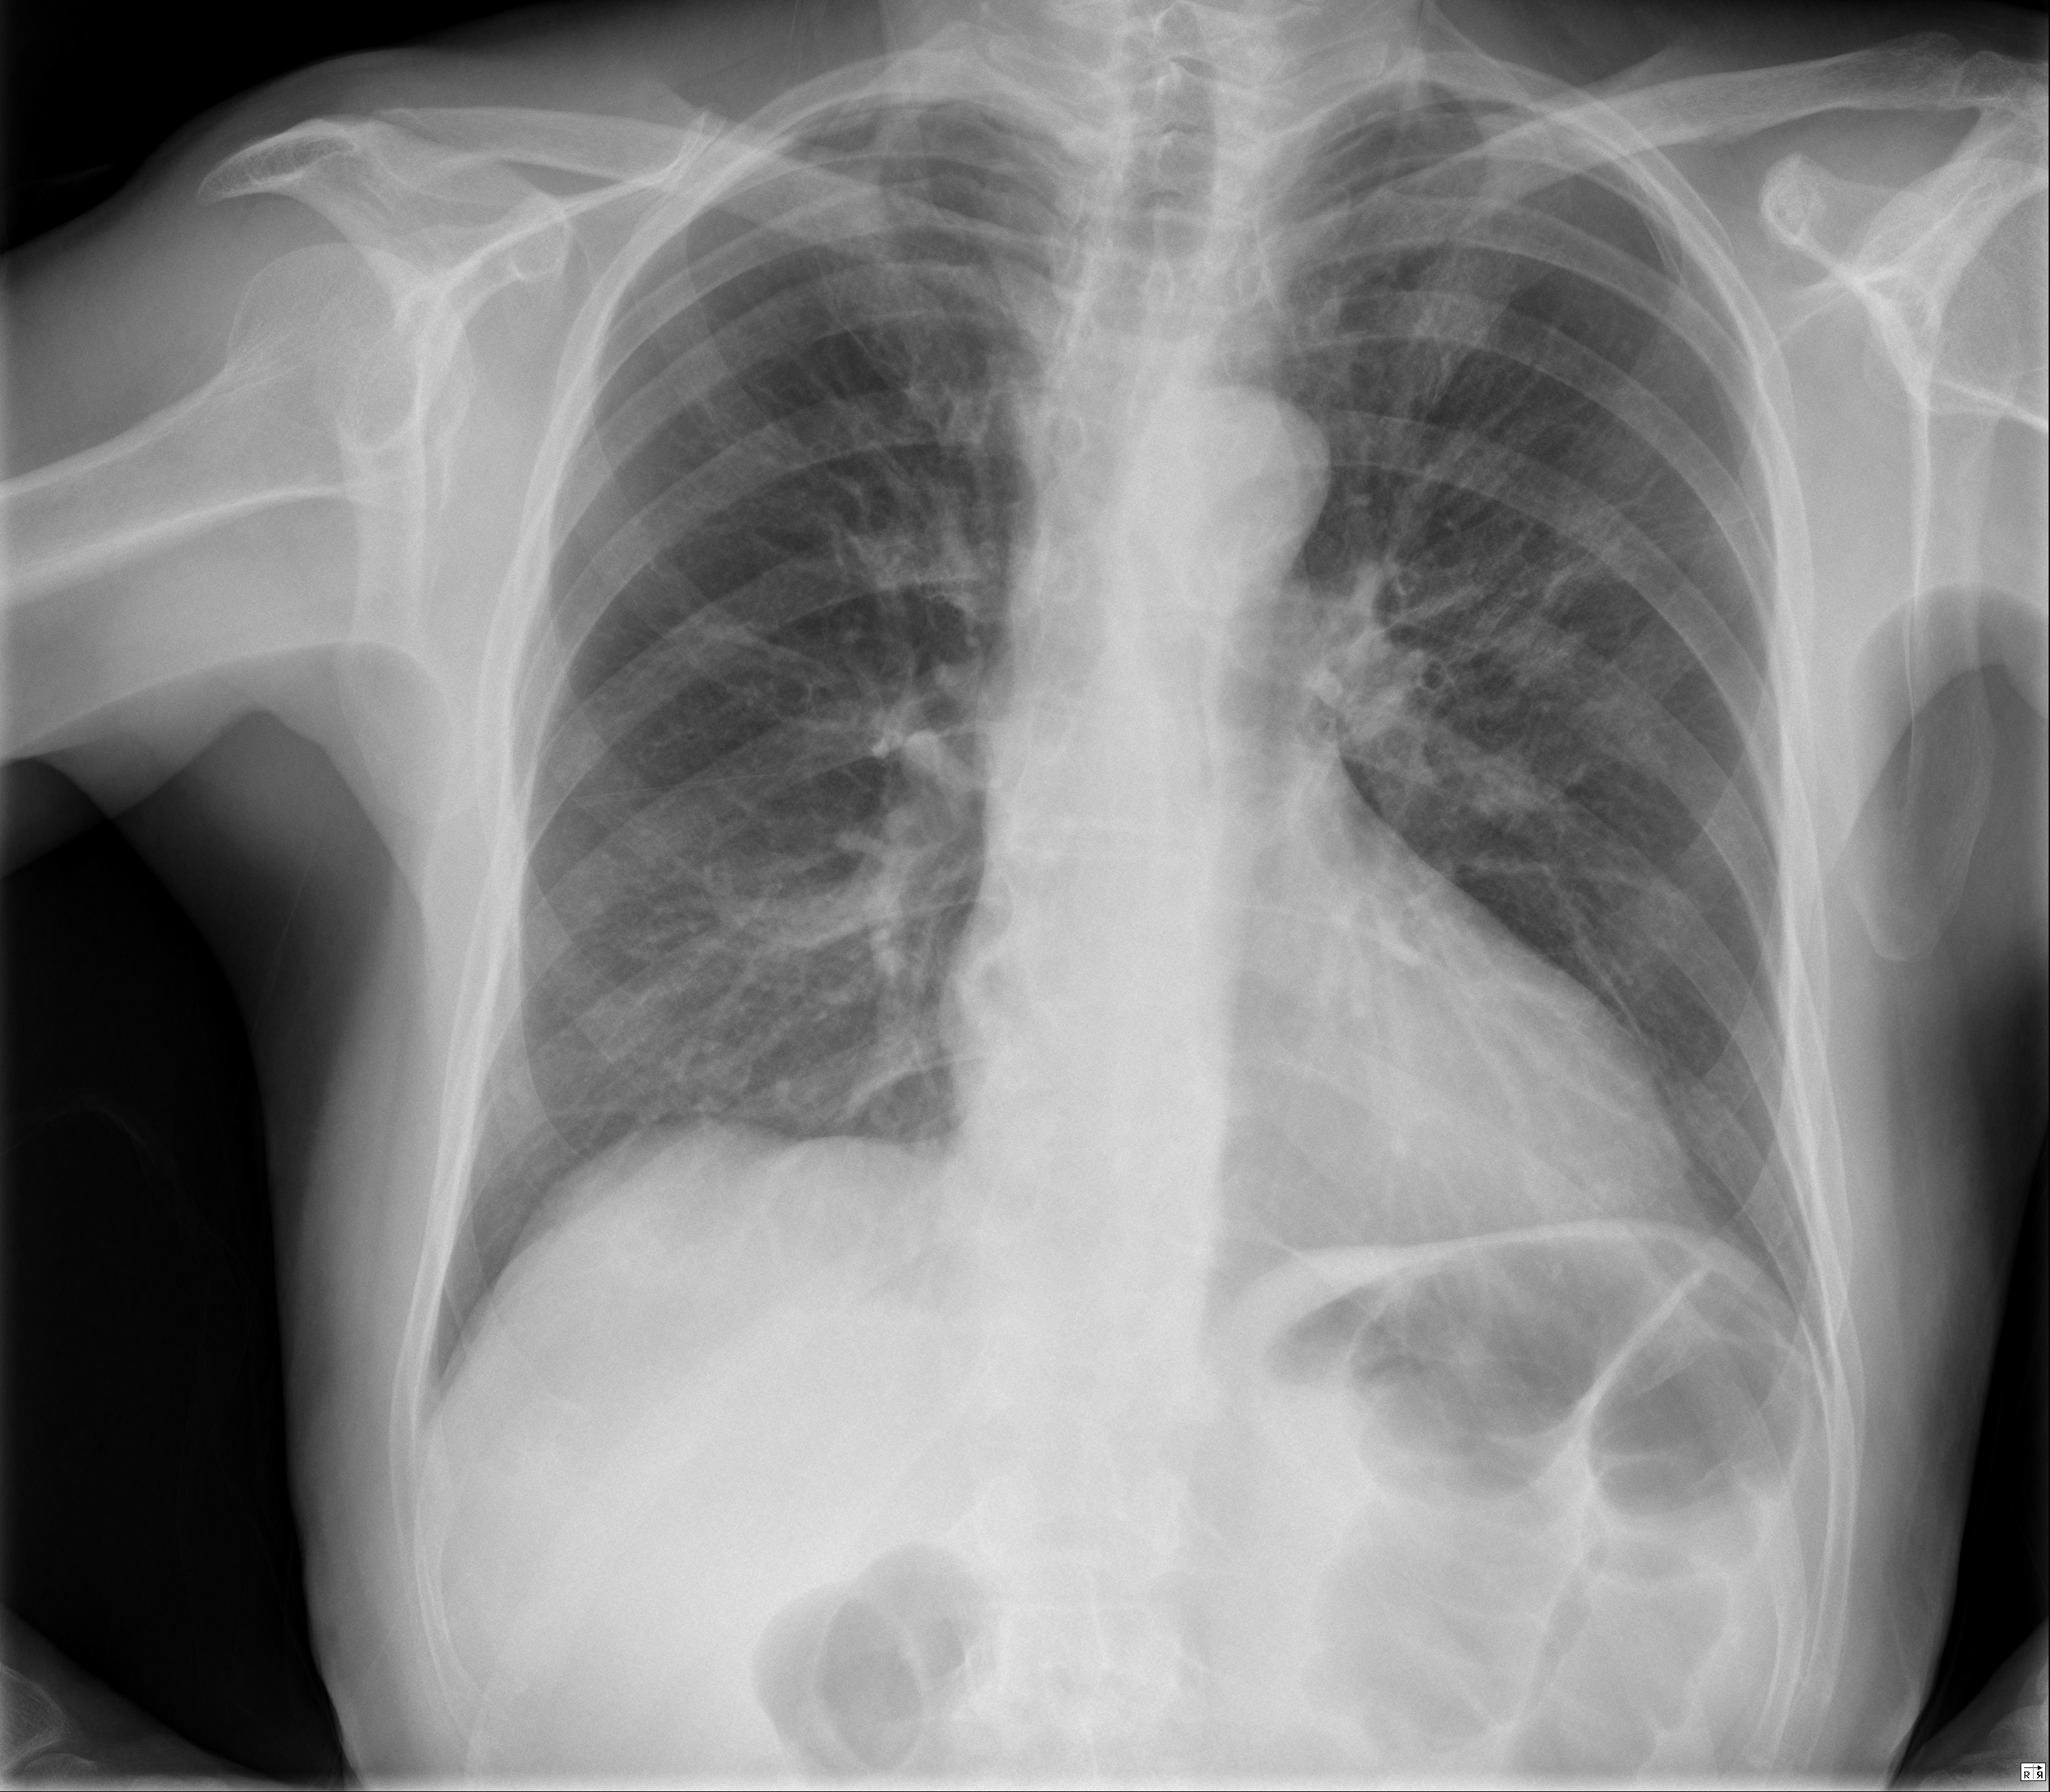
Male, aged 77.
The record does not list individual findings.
Chest X-ray, PA projection.
SARS-CoV-2 swab:
Positive (virus detected).